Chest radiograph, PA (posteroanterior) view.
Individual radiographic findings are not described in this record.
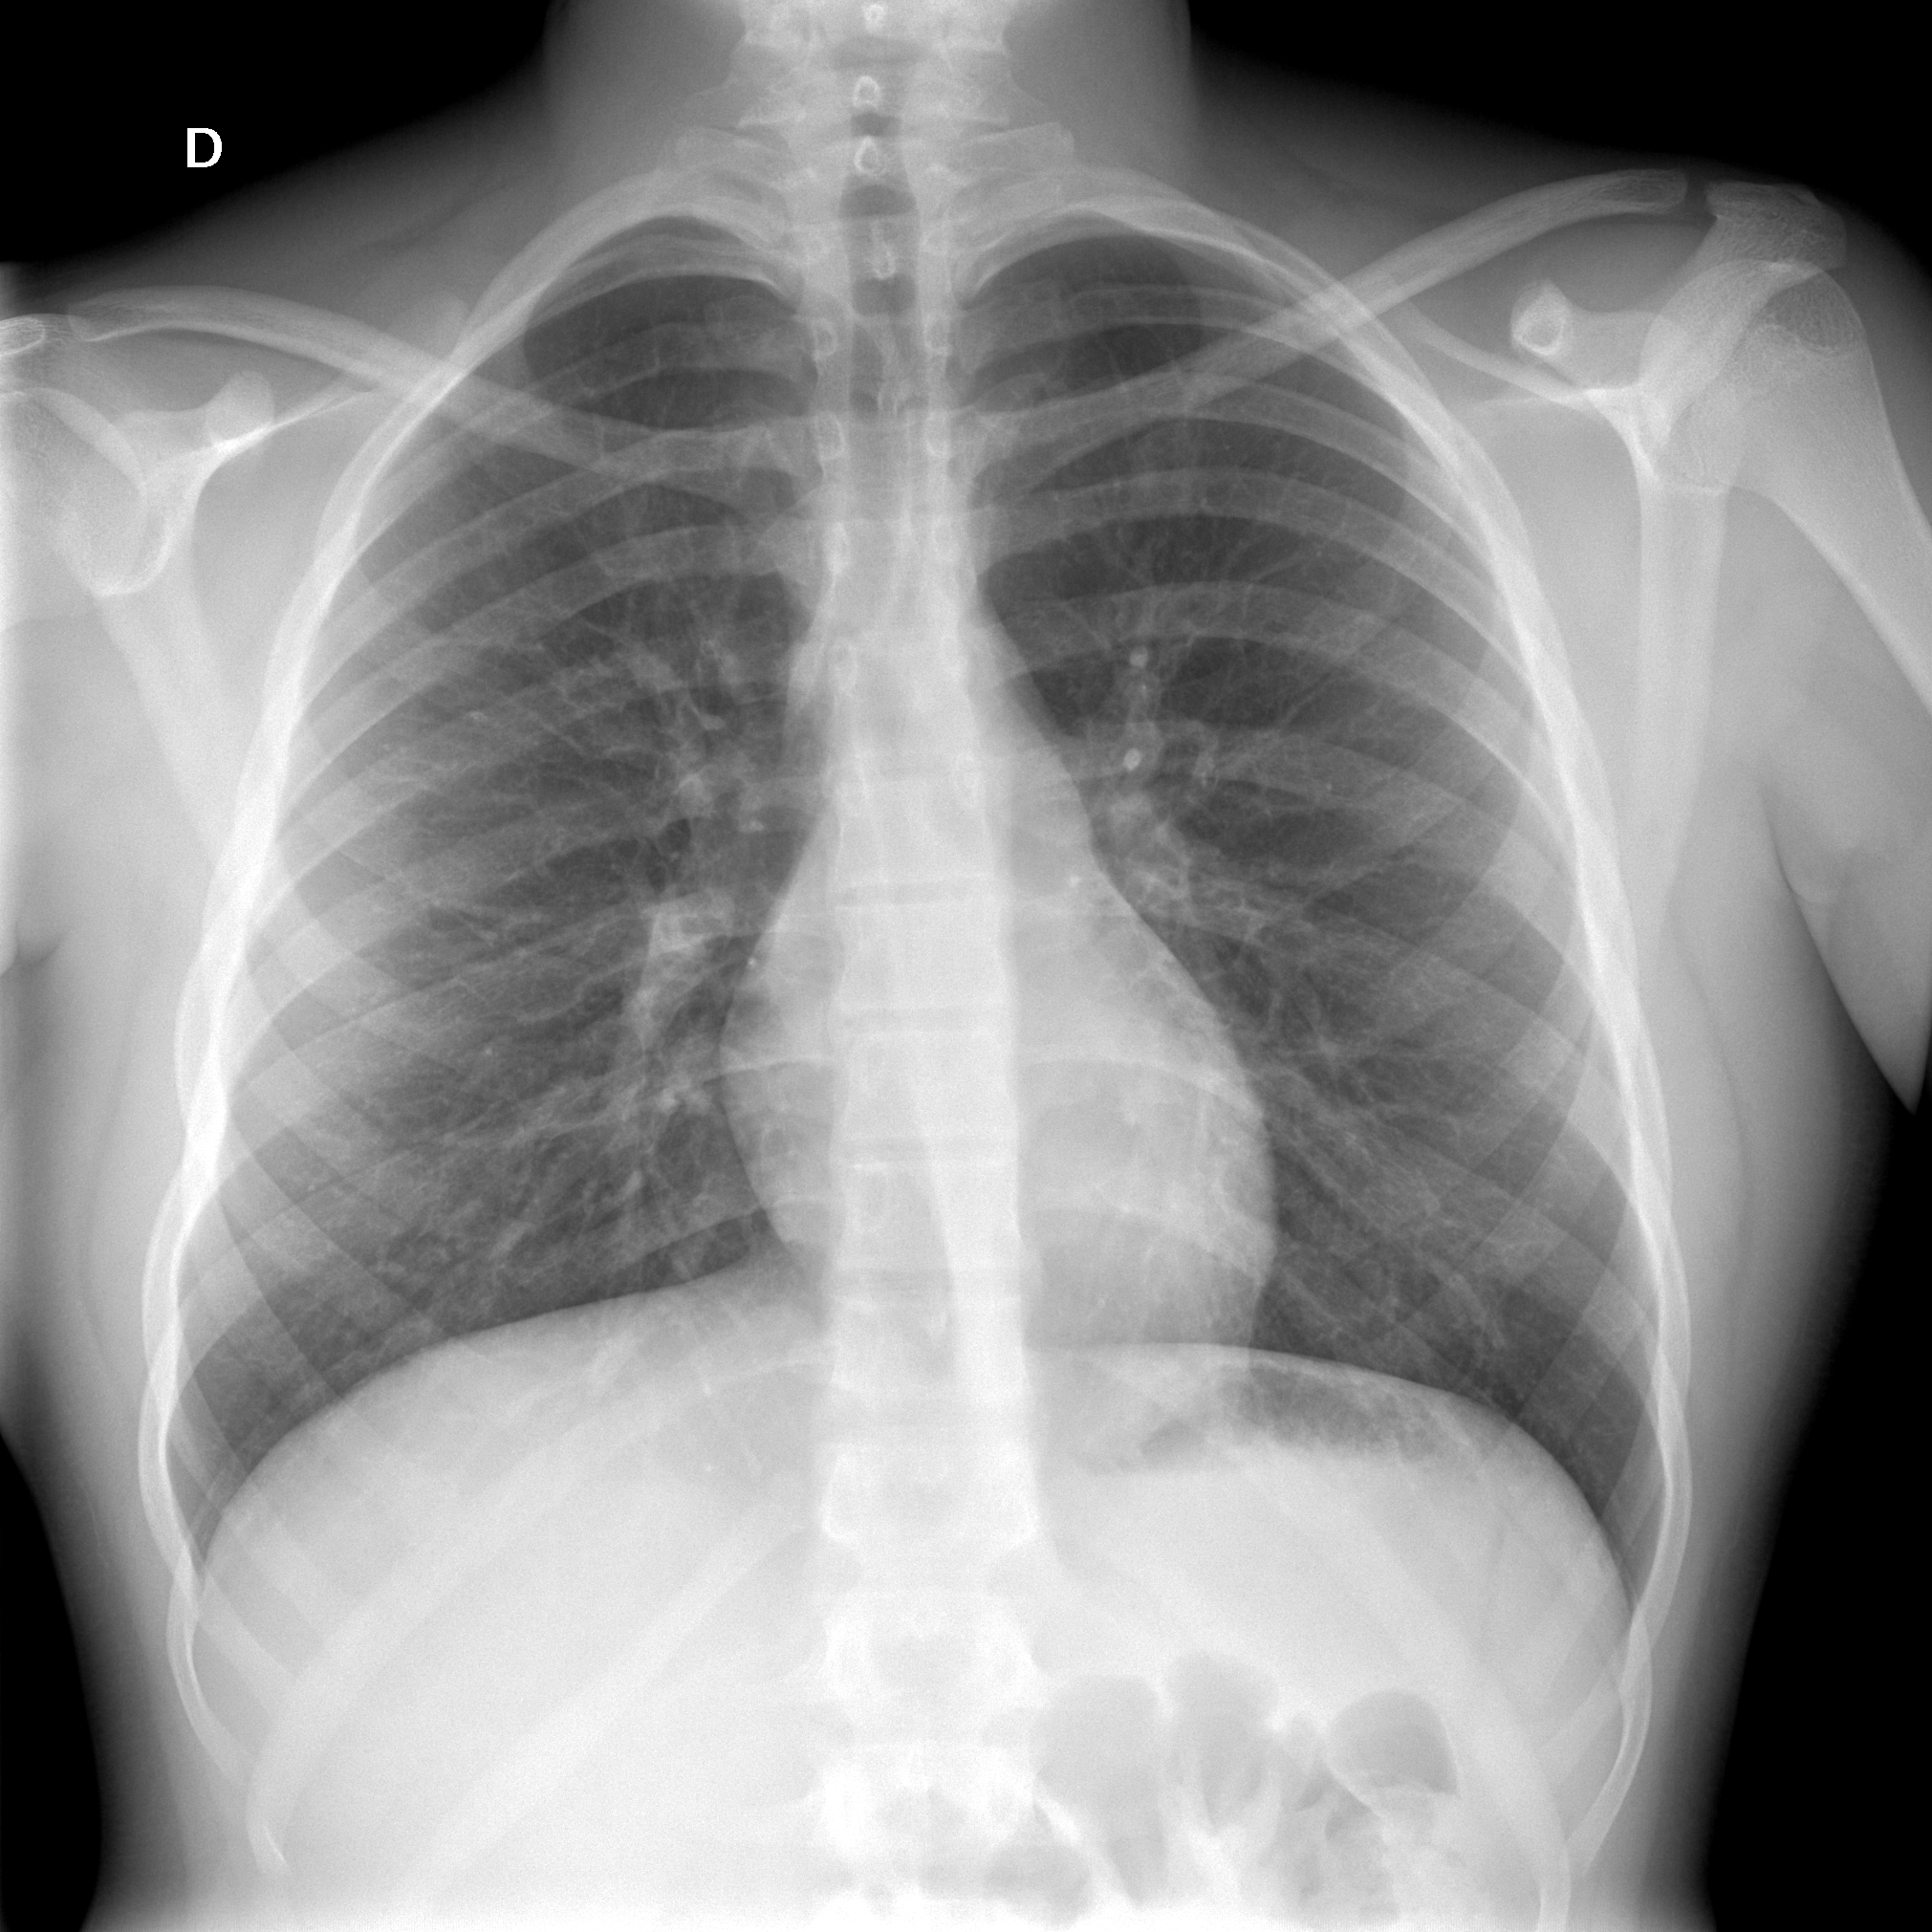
{"sars_cov_2_swab": "negative (virus not detected)", "finding_label": "no apparent lung finding recorded"}